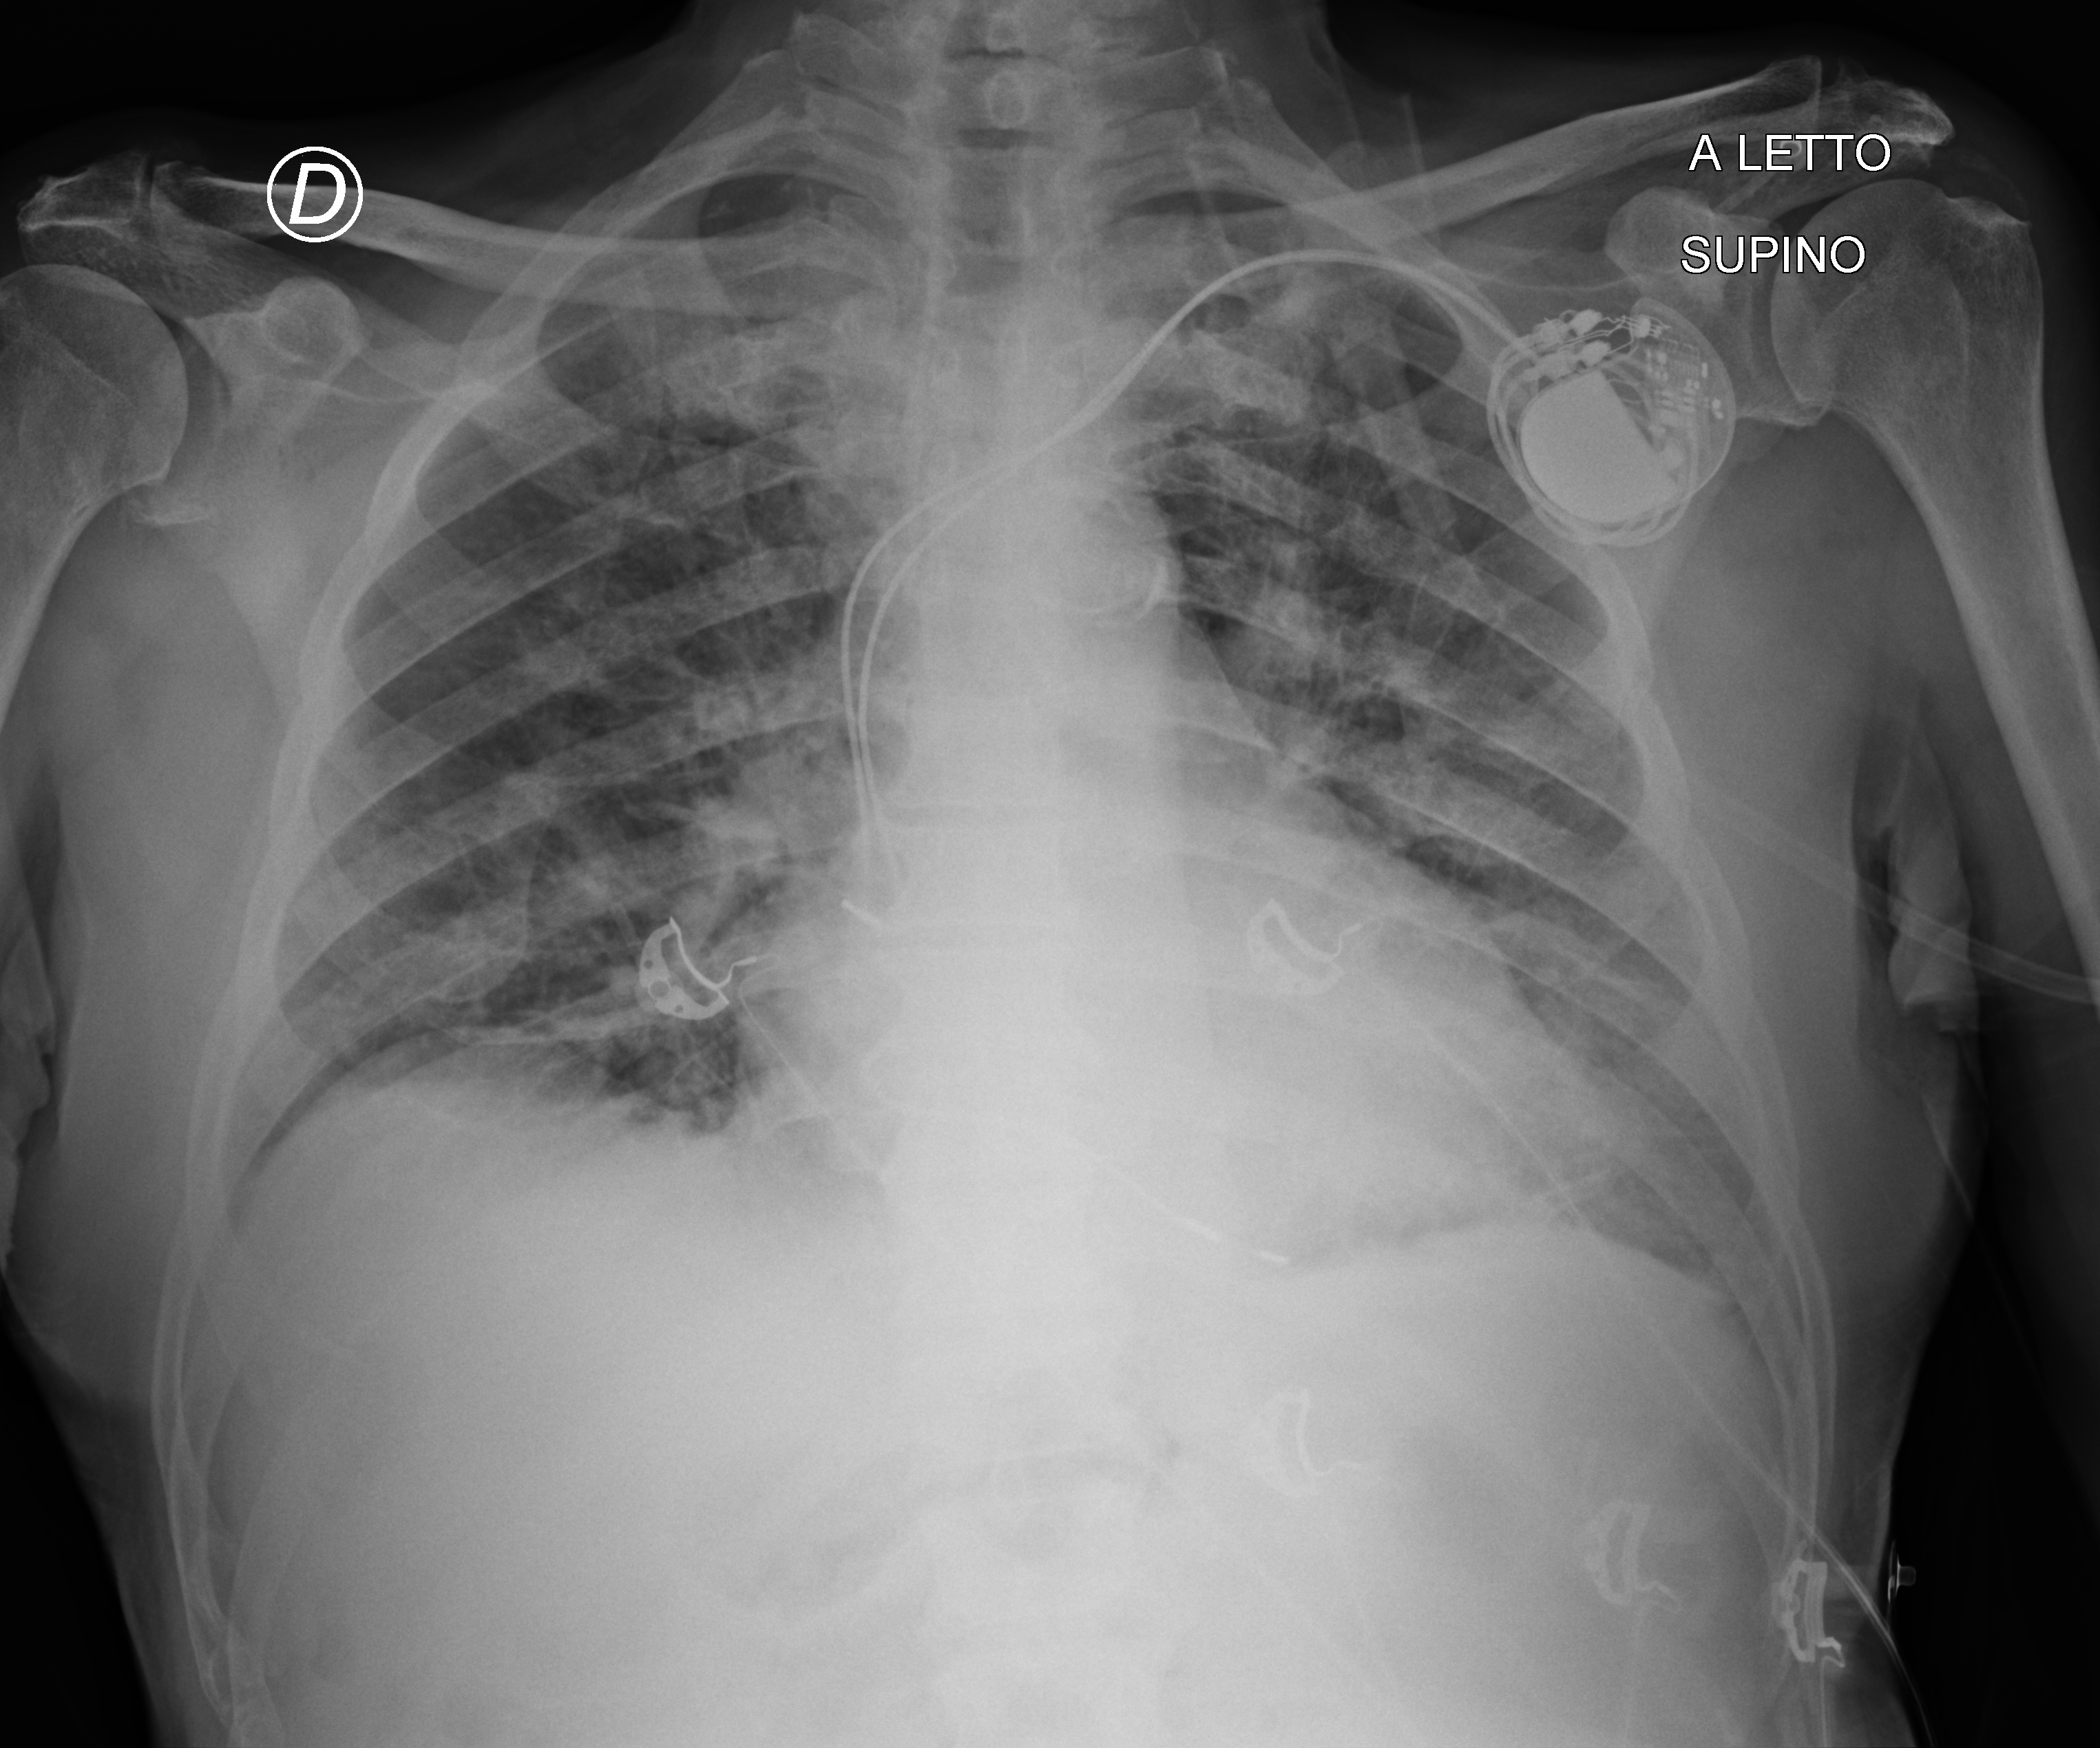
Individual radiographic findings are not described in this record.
Chest radiograph, AP (anteroposterior) view.
The patient tested negative for COVID-19 on a nasopharyngeal swab.
The examination was classed as showing a radiological finding.